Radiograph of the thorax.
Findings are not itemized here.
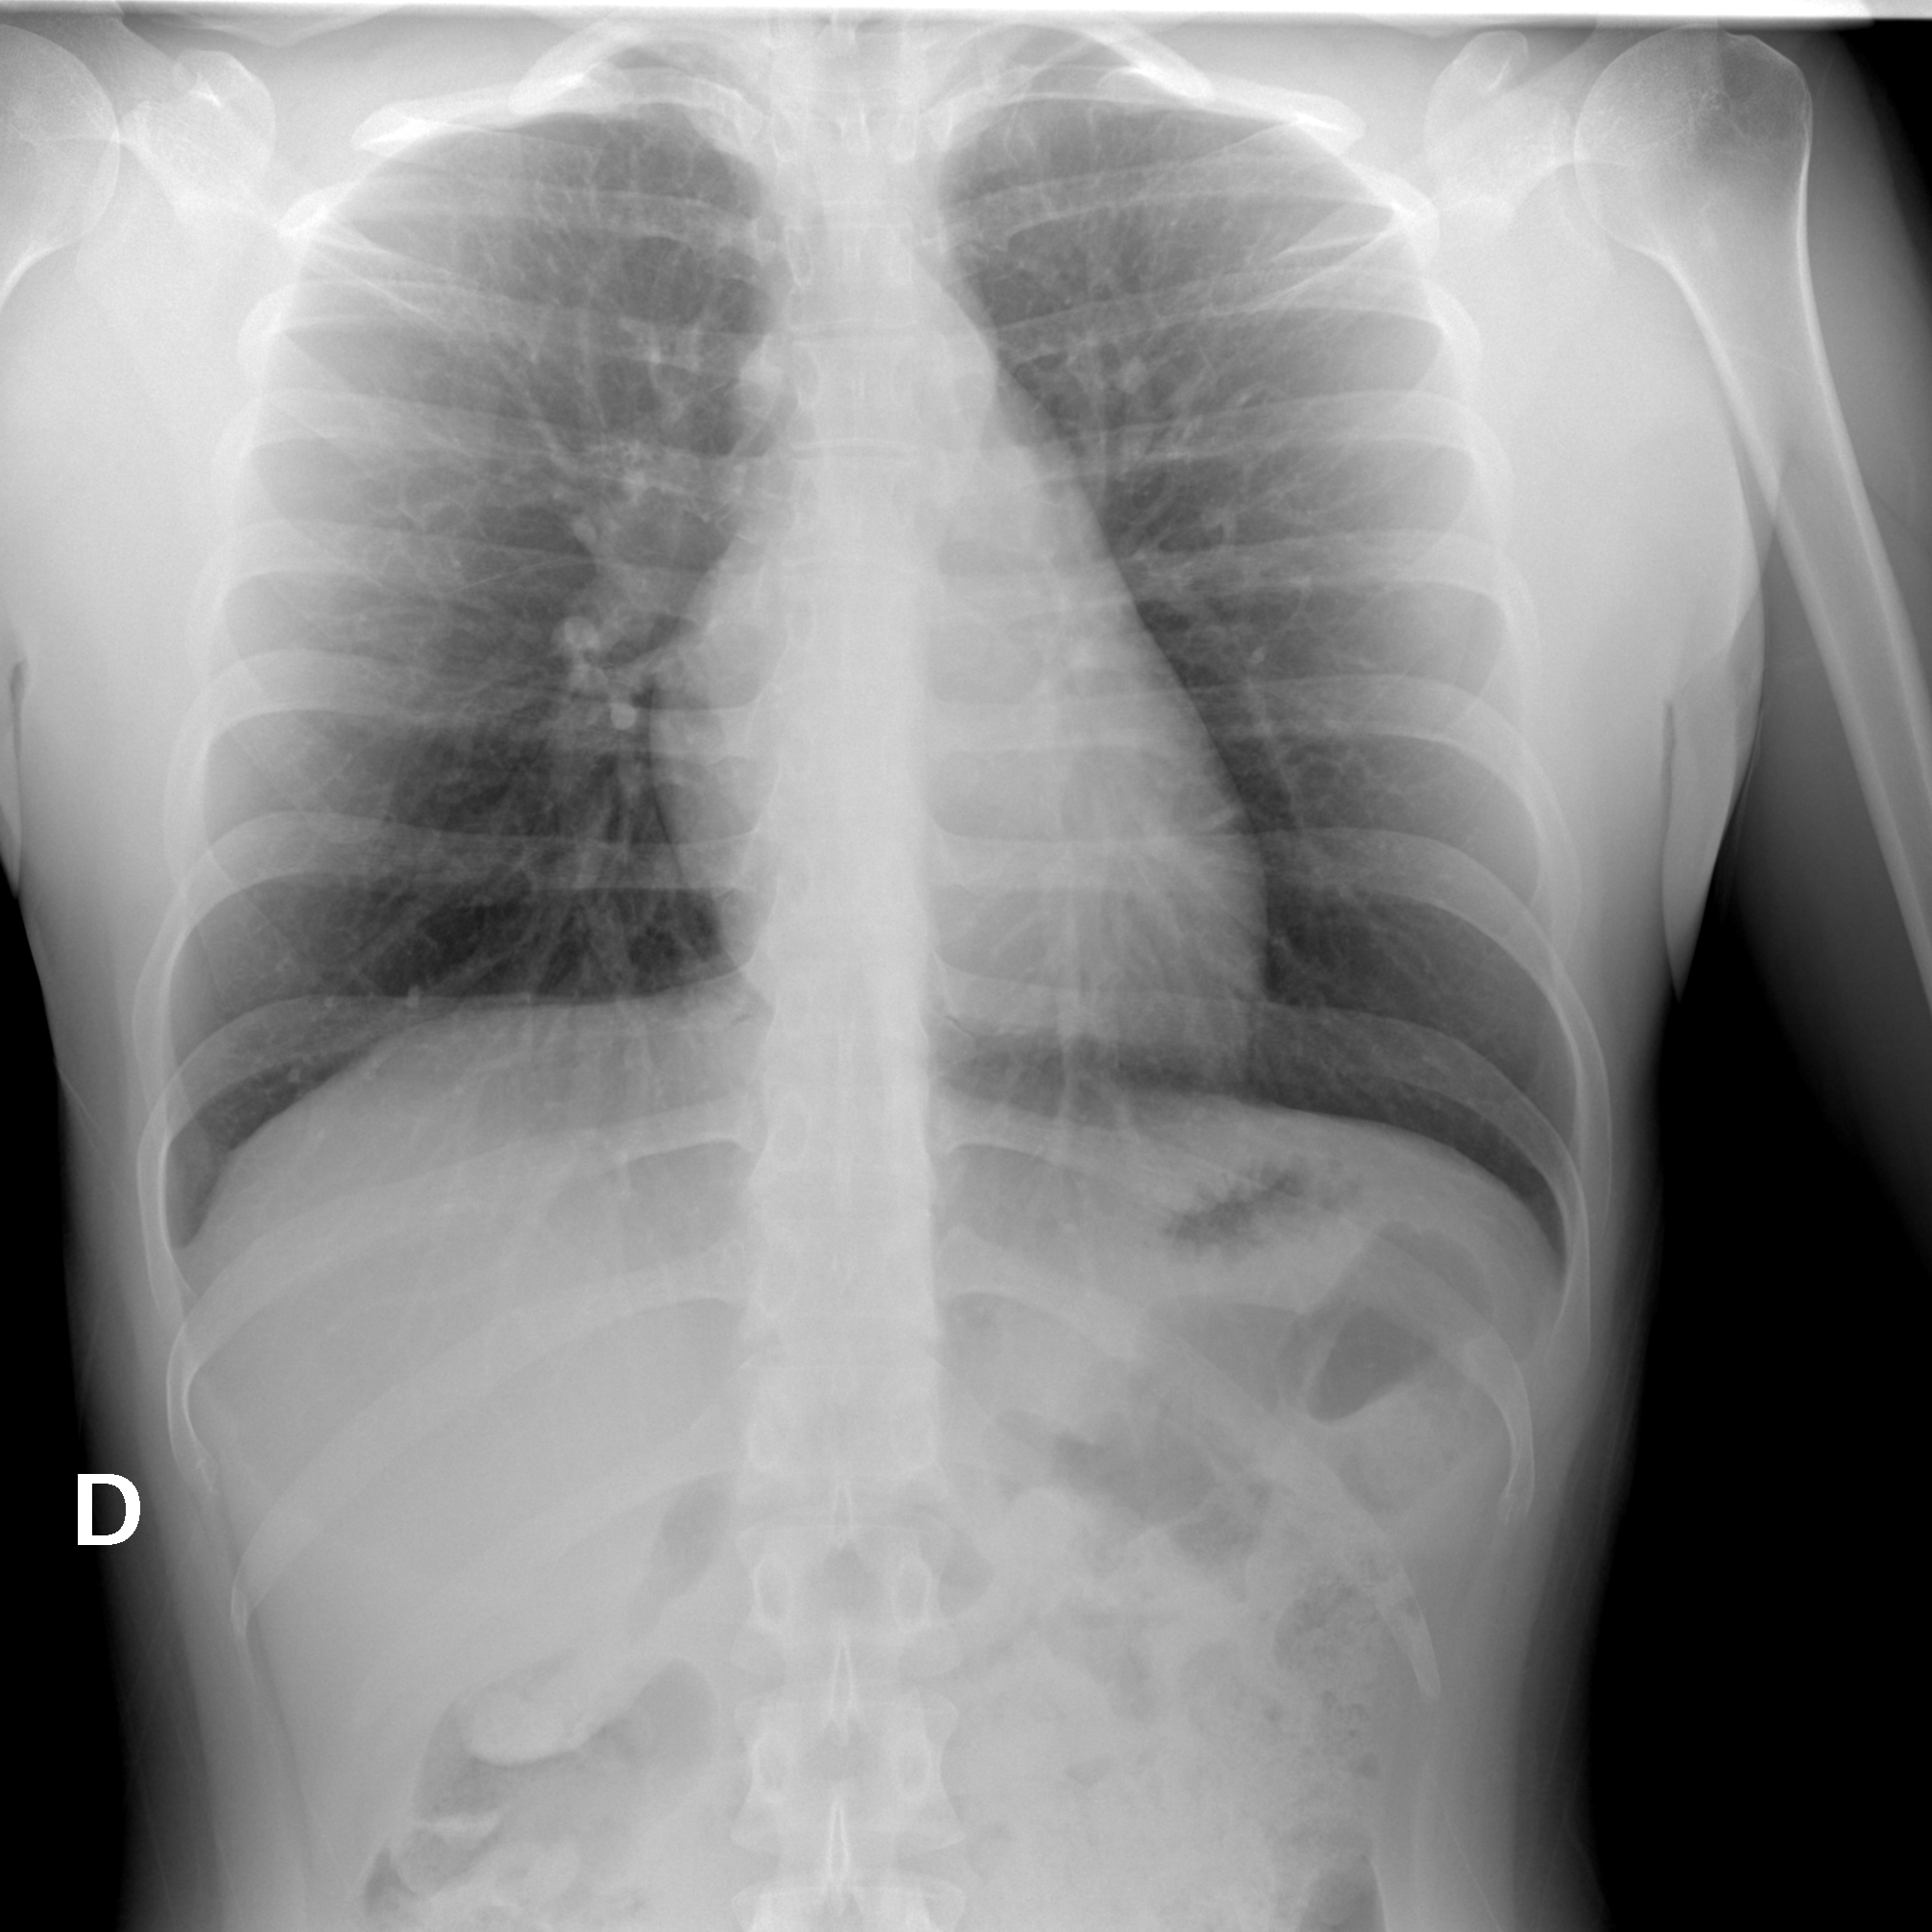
The nasopharyngeal swab was positive for SARS-CoV-2.